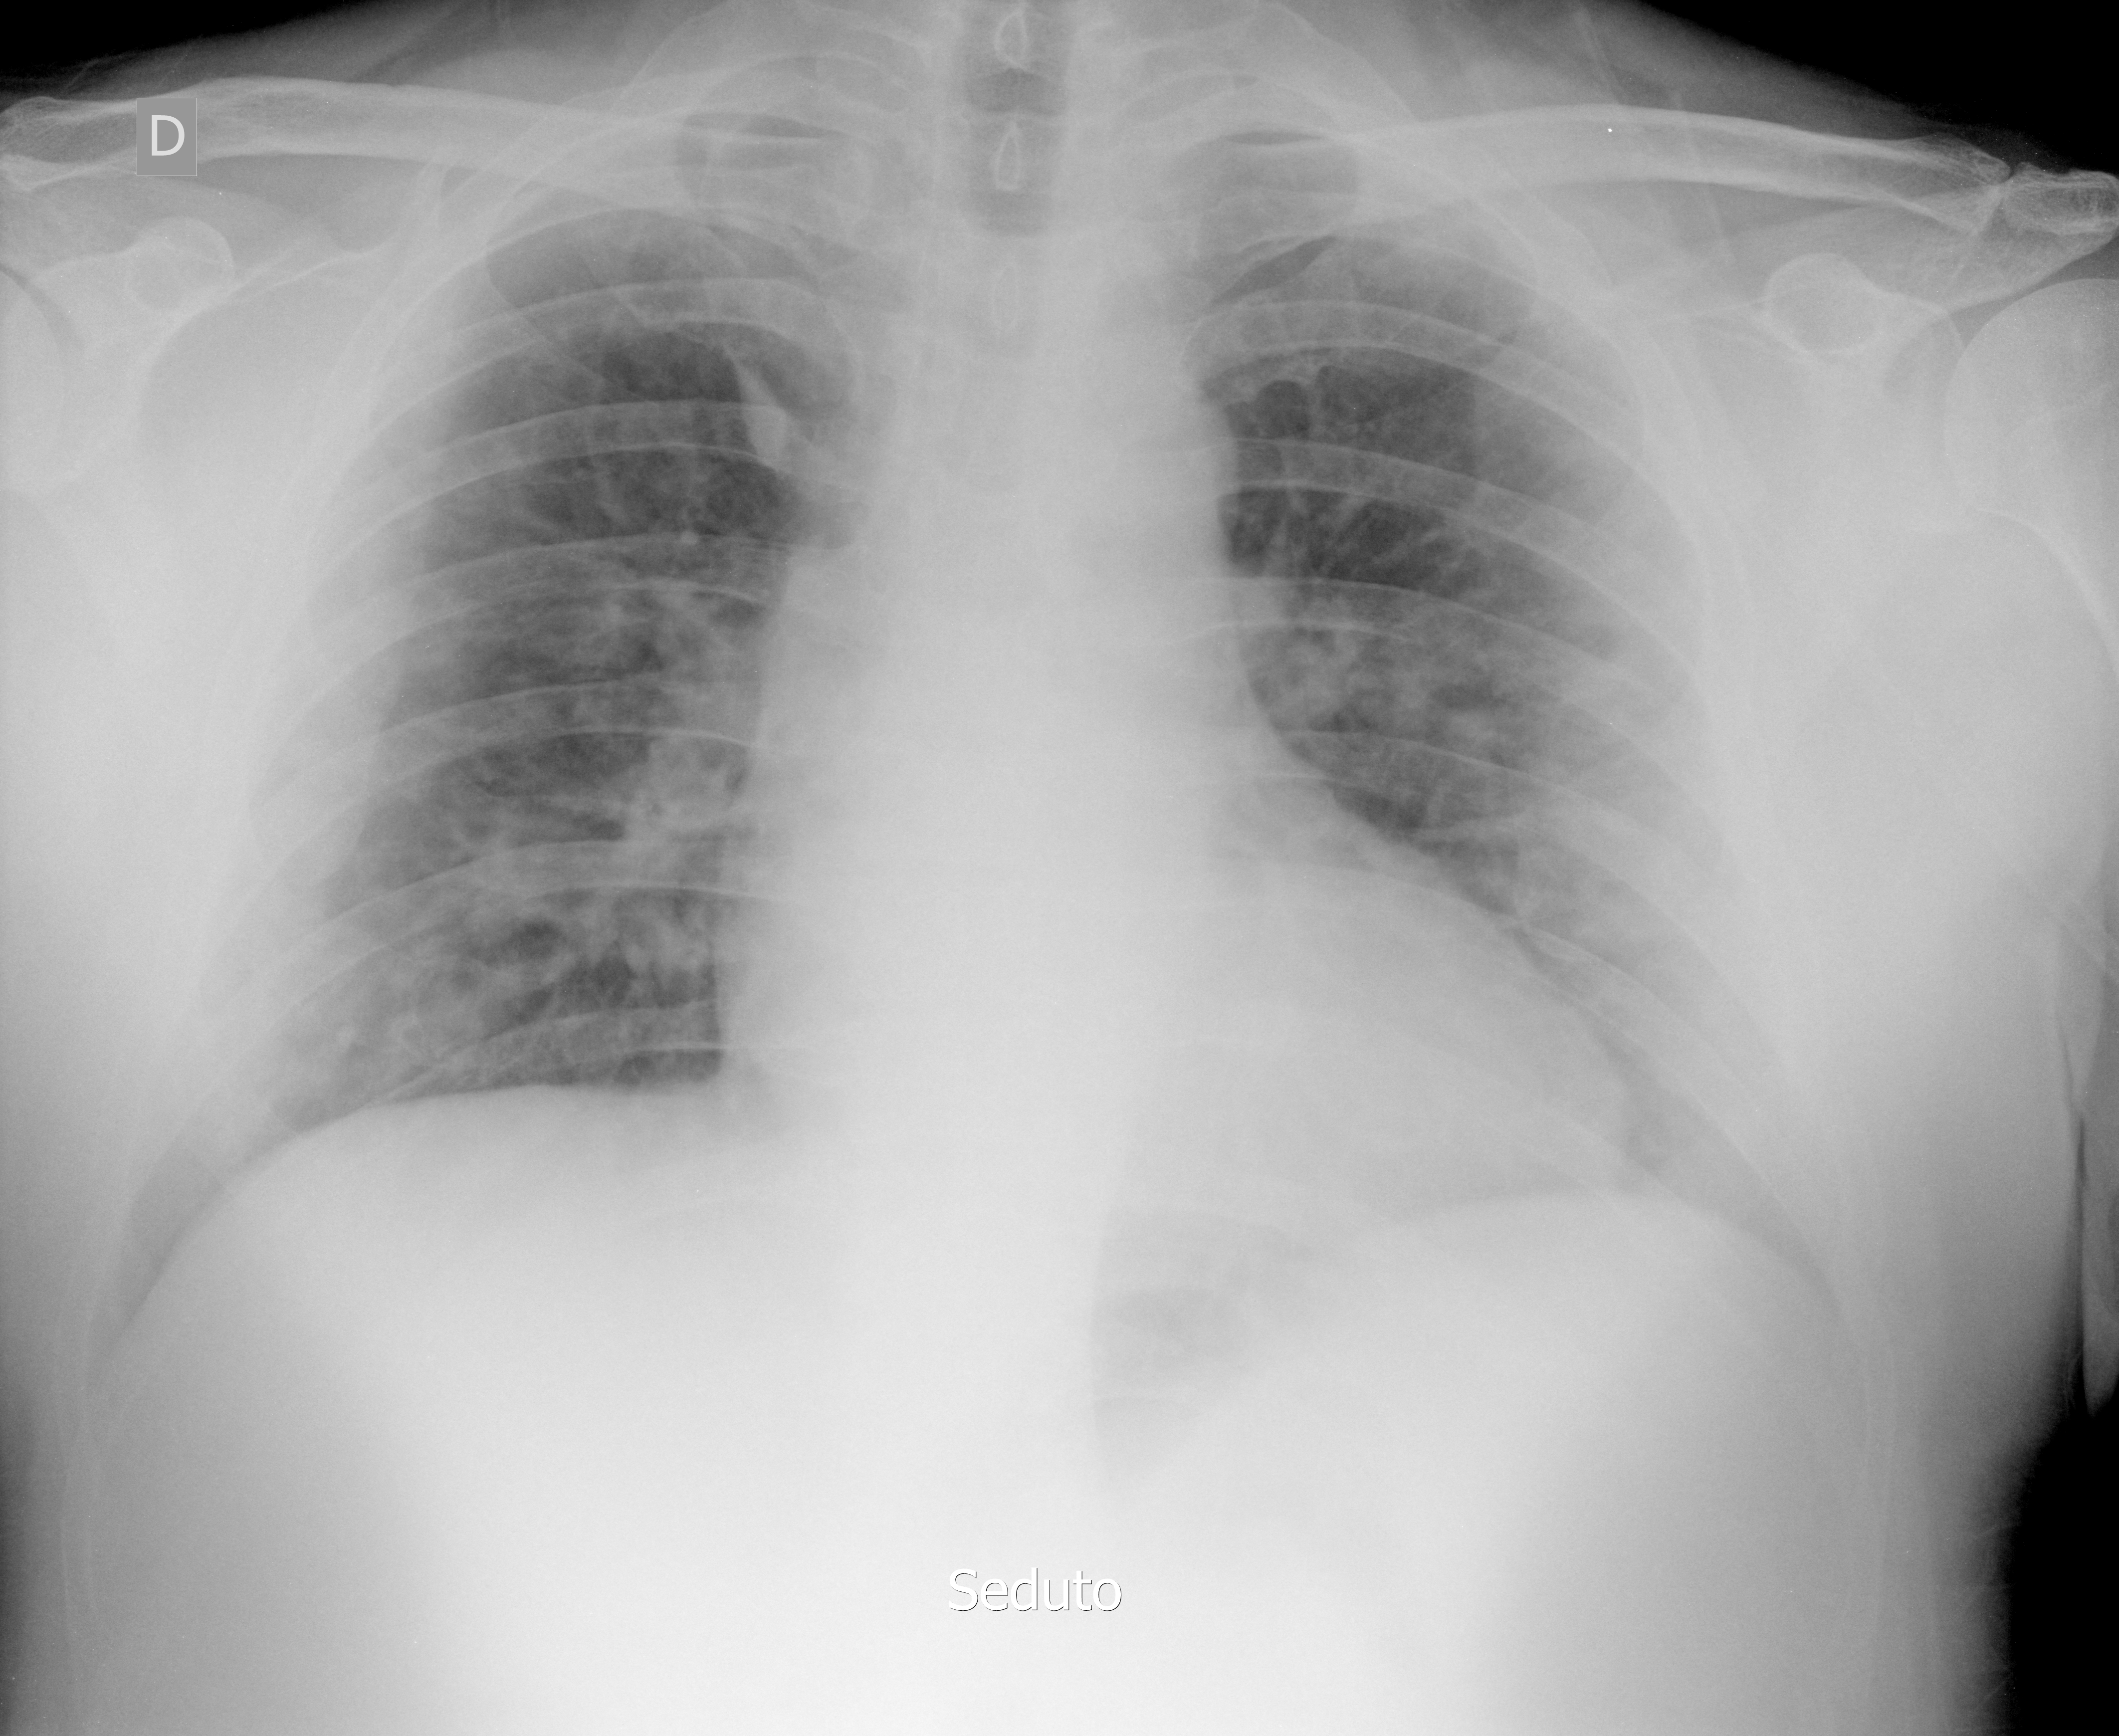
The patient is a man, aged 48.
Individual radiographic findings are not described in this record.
This is a chest radiograph in the anteroposterior (AP) projection.
The patient tested positive for COVID-19 on a nasopharyngeal swab.